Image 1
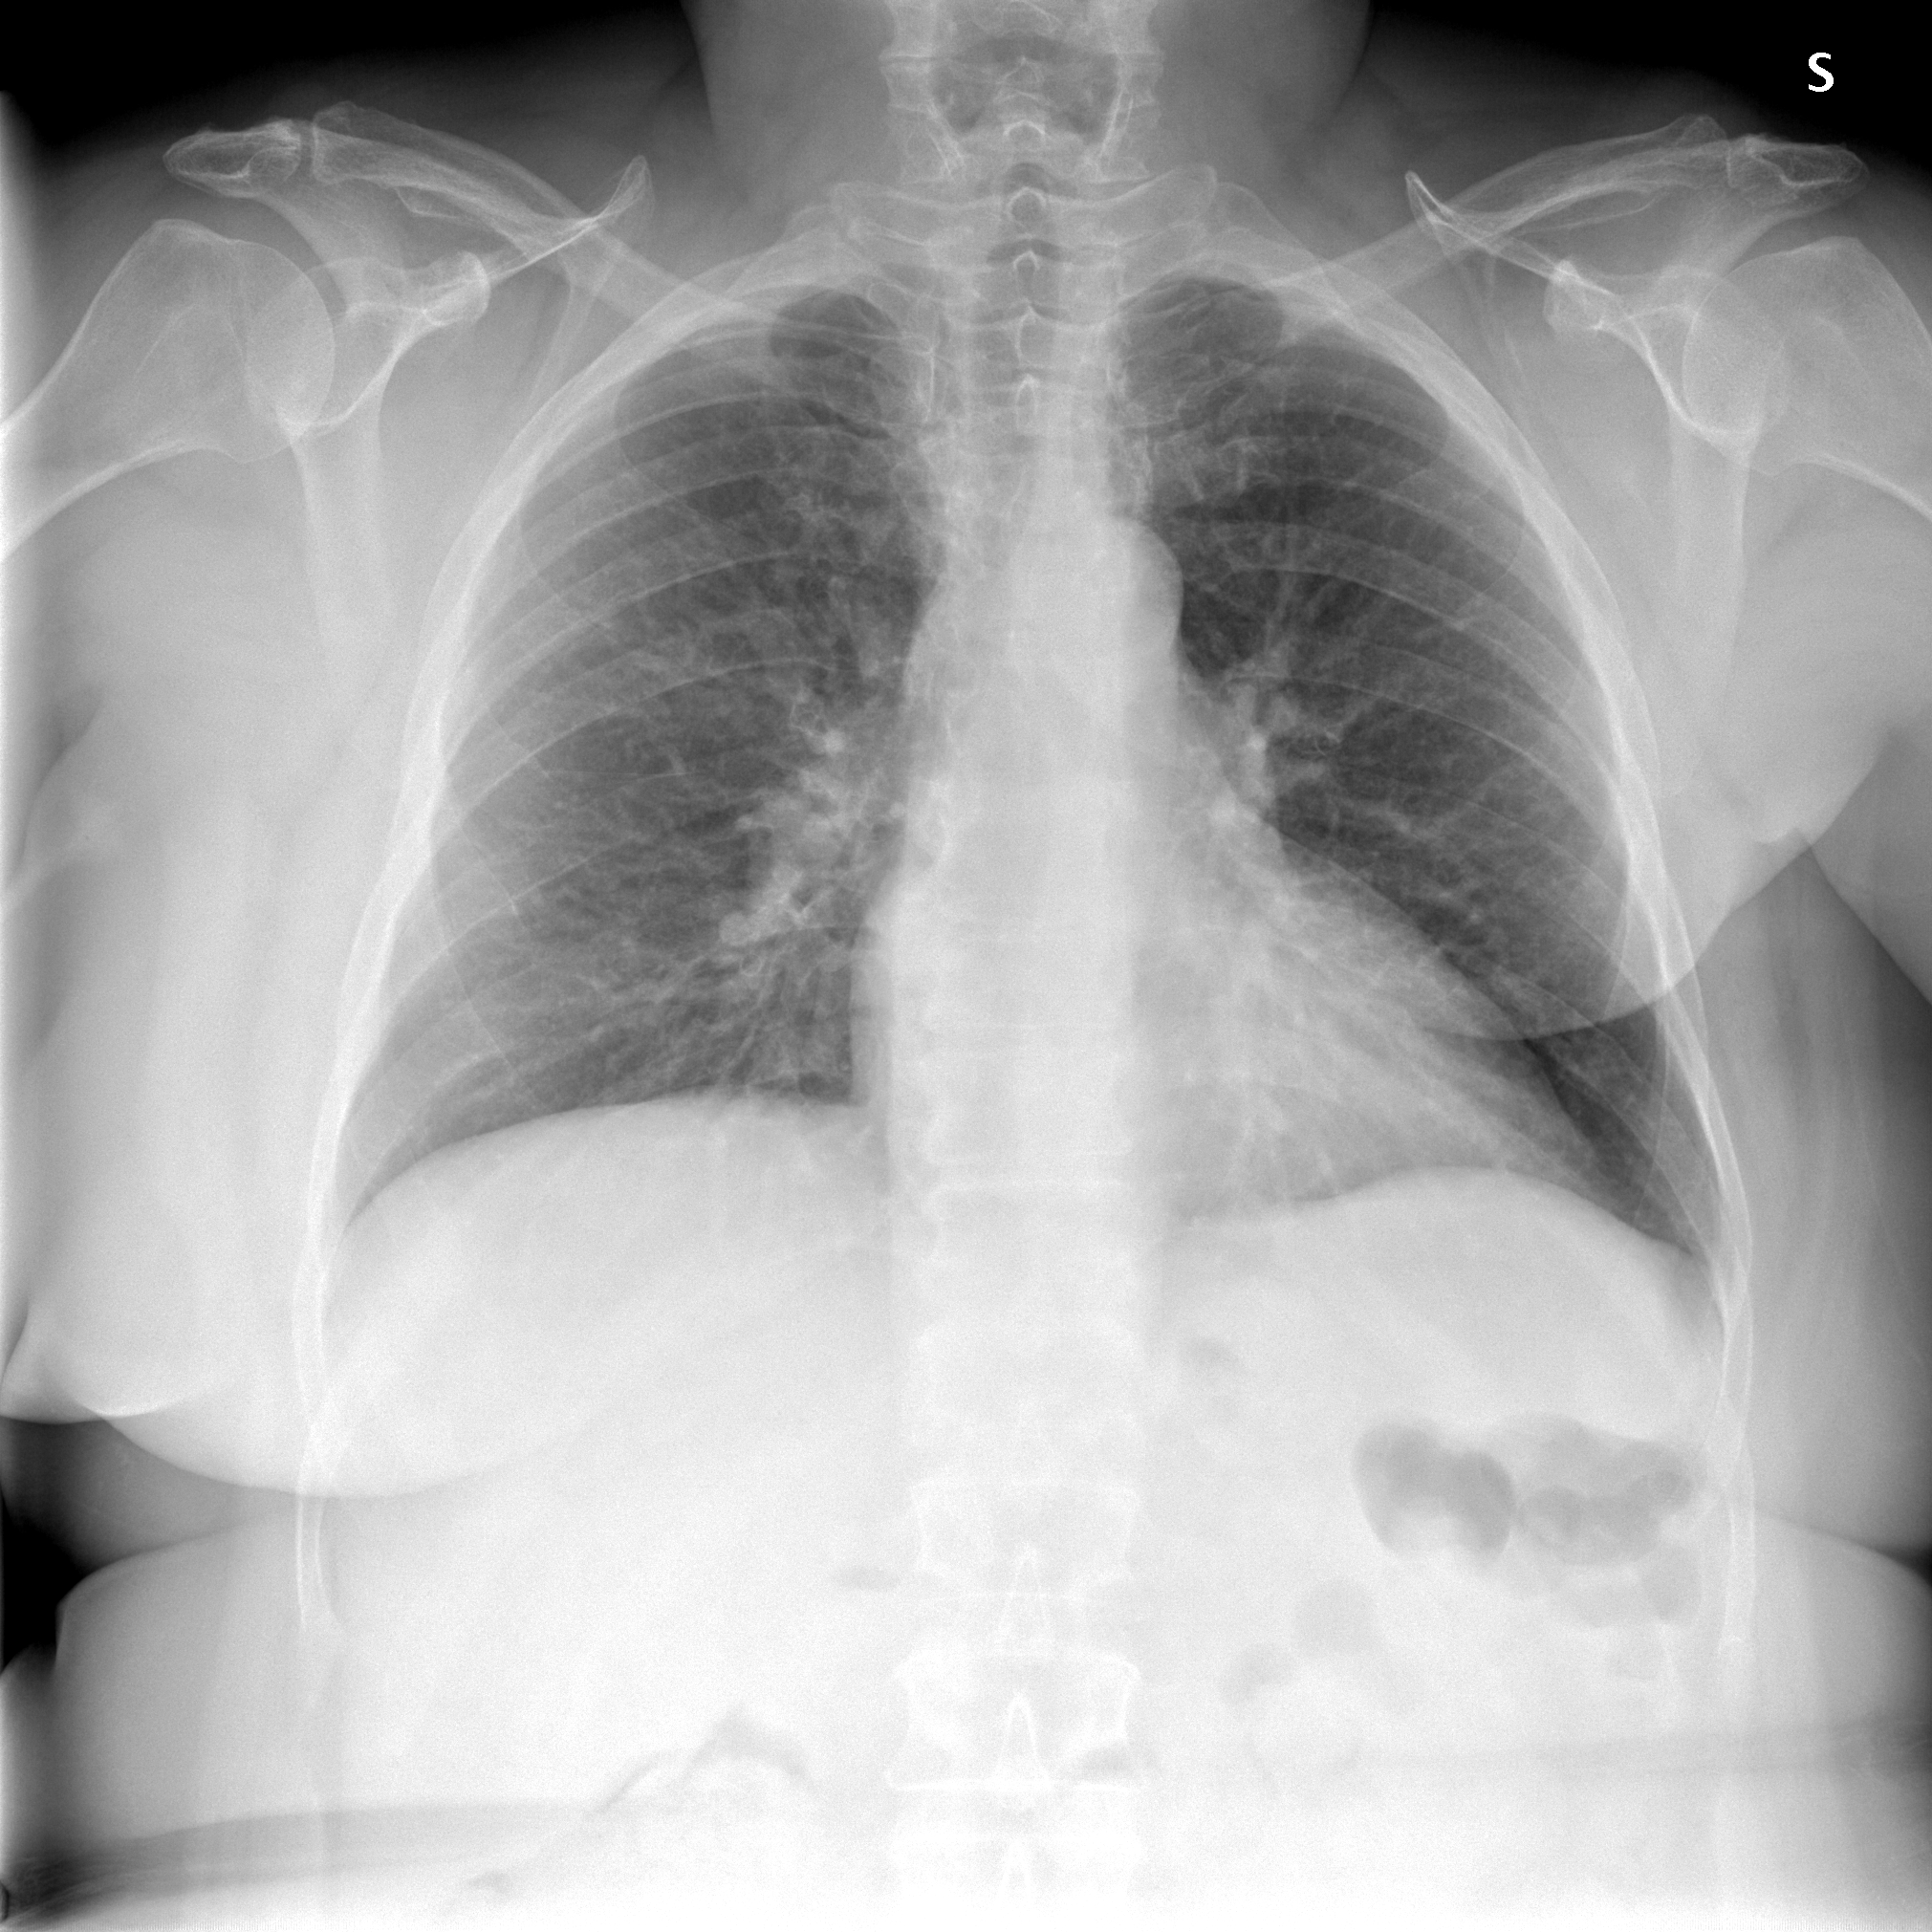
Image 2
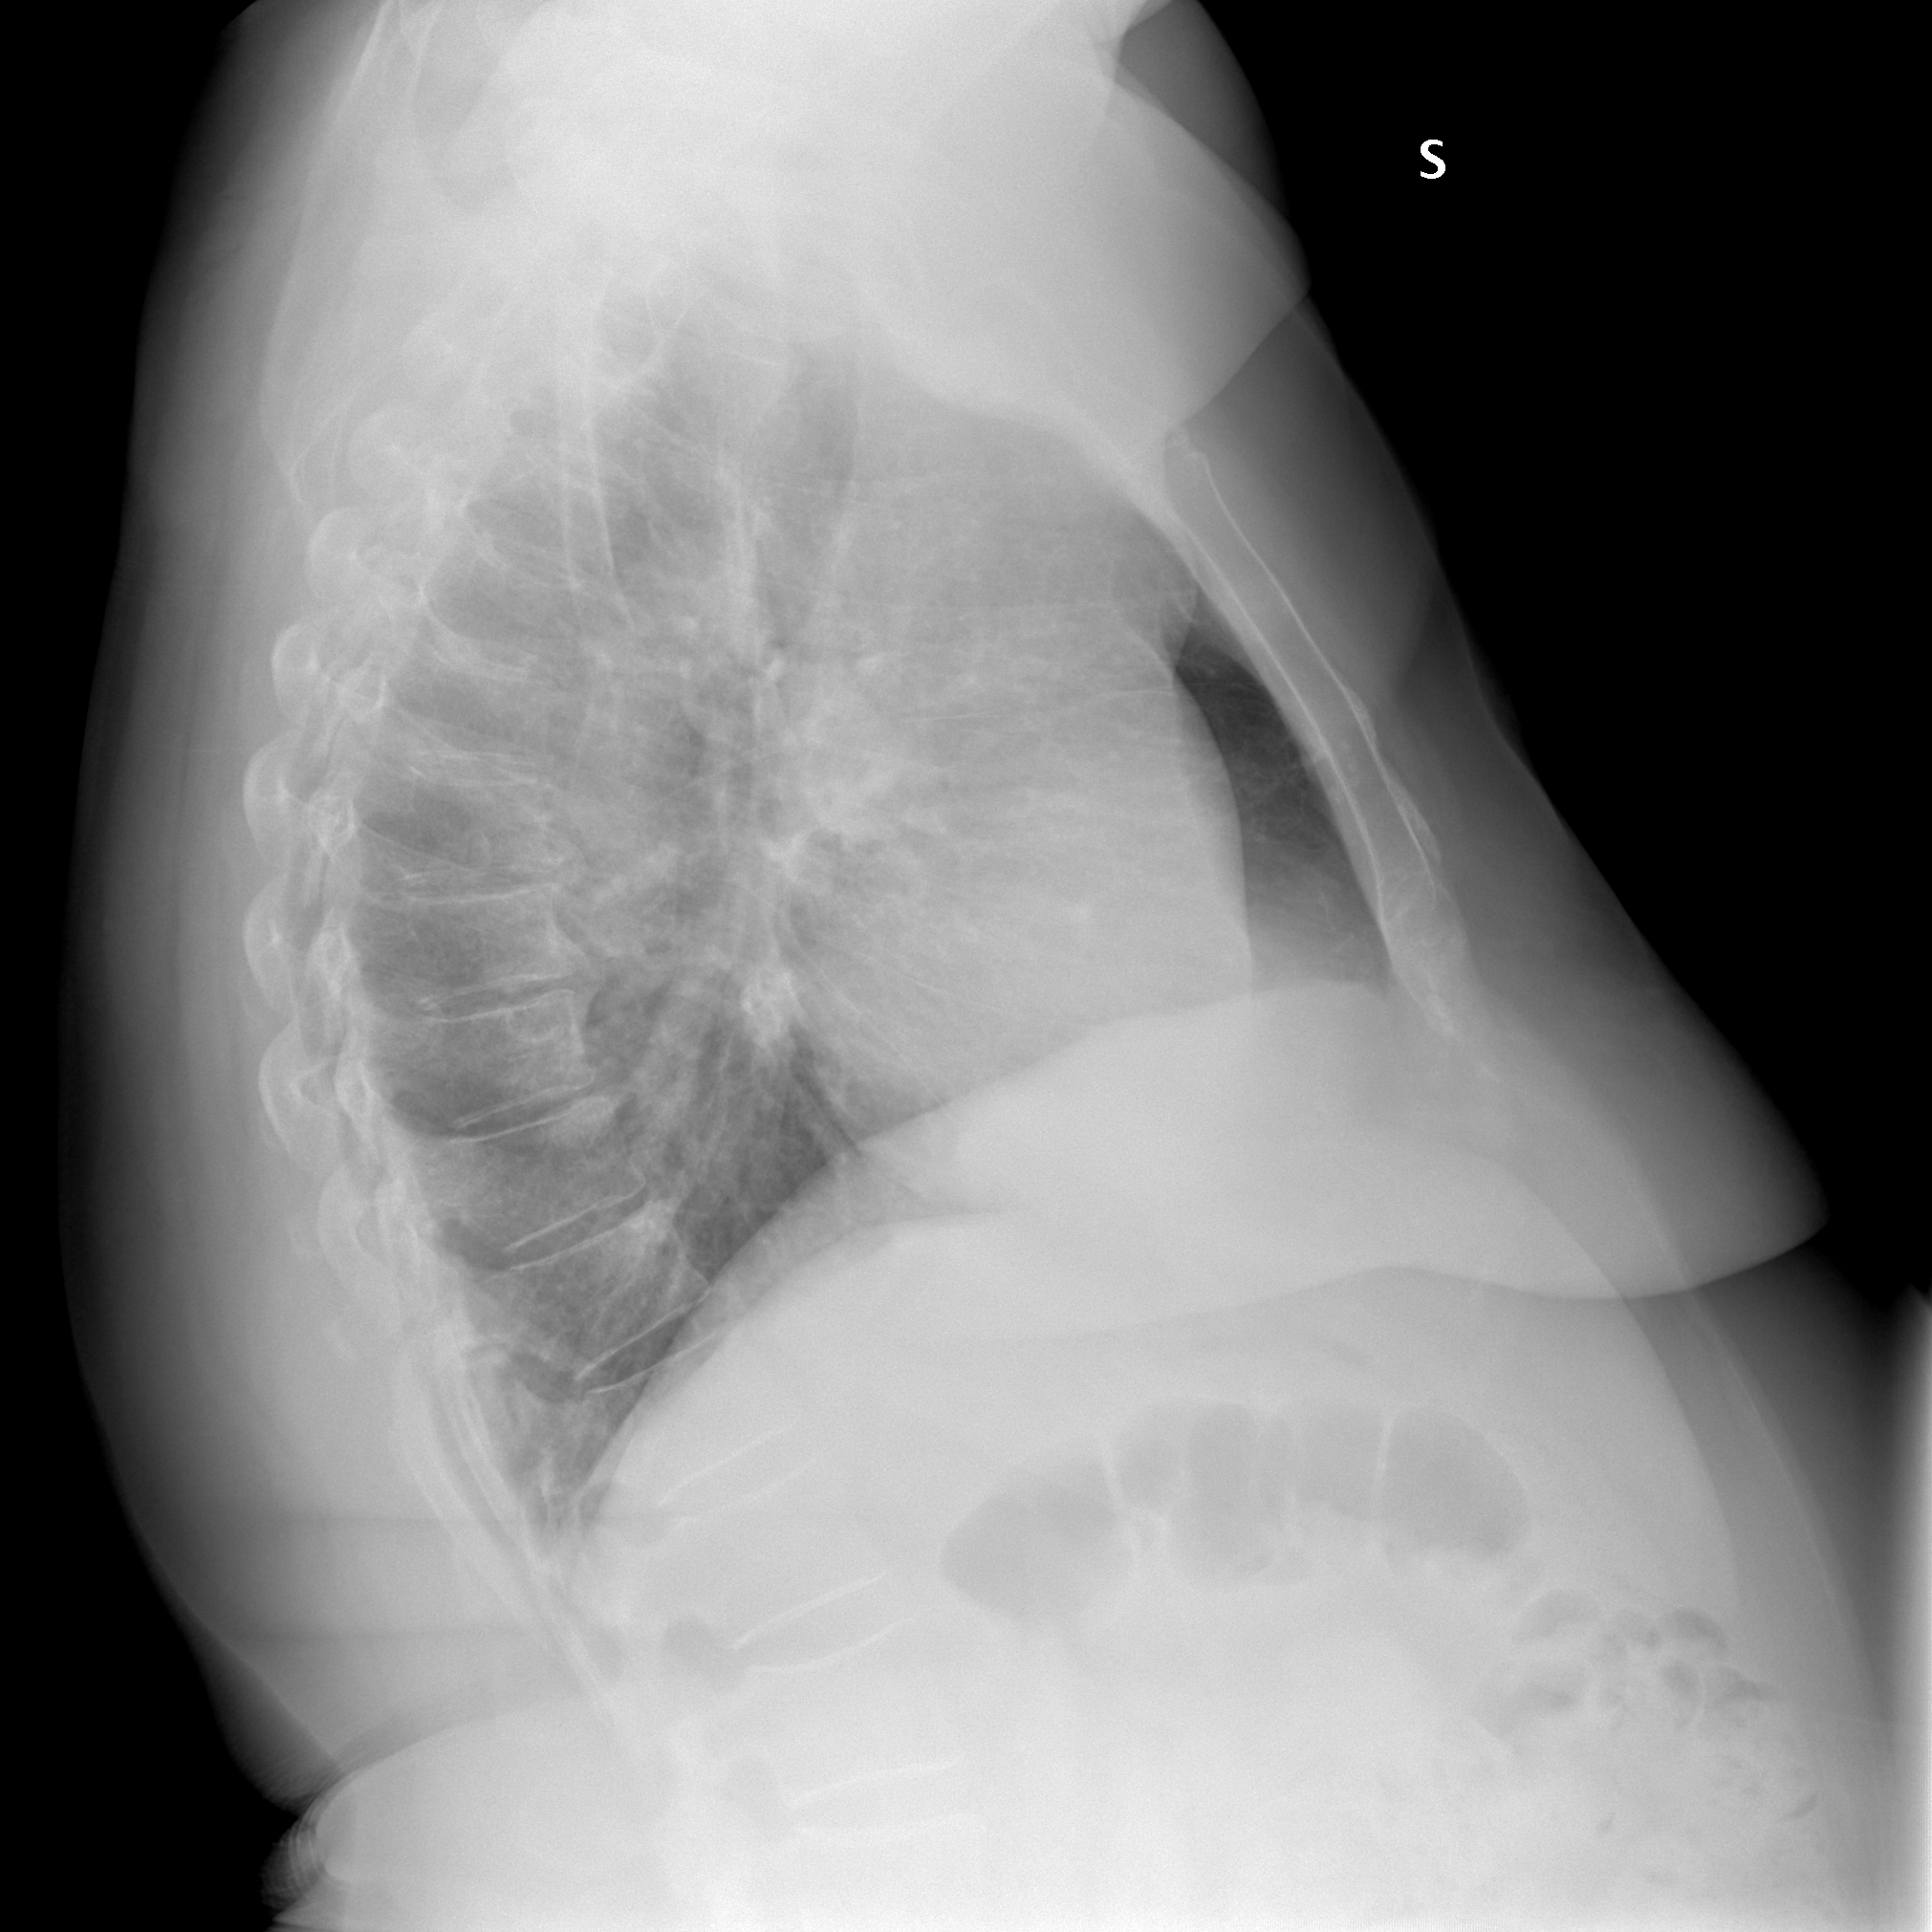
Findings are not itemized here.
{
  "exam": "chest radiograph",
  "projection": "PA (Image 1), lateral (Image 2)",
  "covid19_swab": "negative",
  "recorded_assessment": "no apparent lung pathology"
}